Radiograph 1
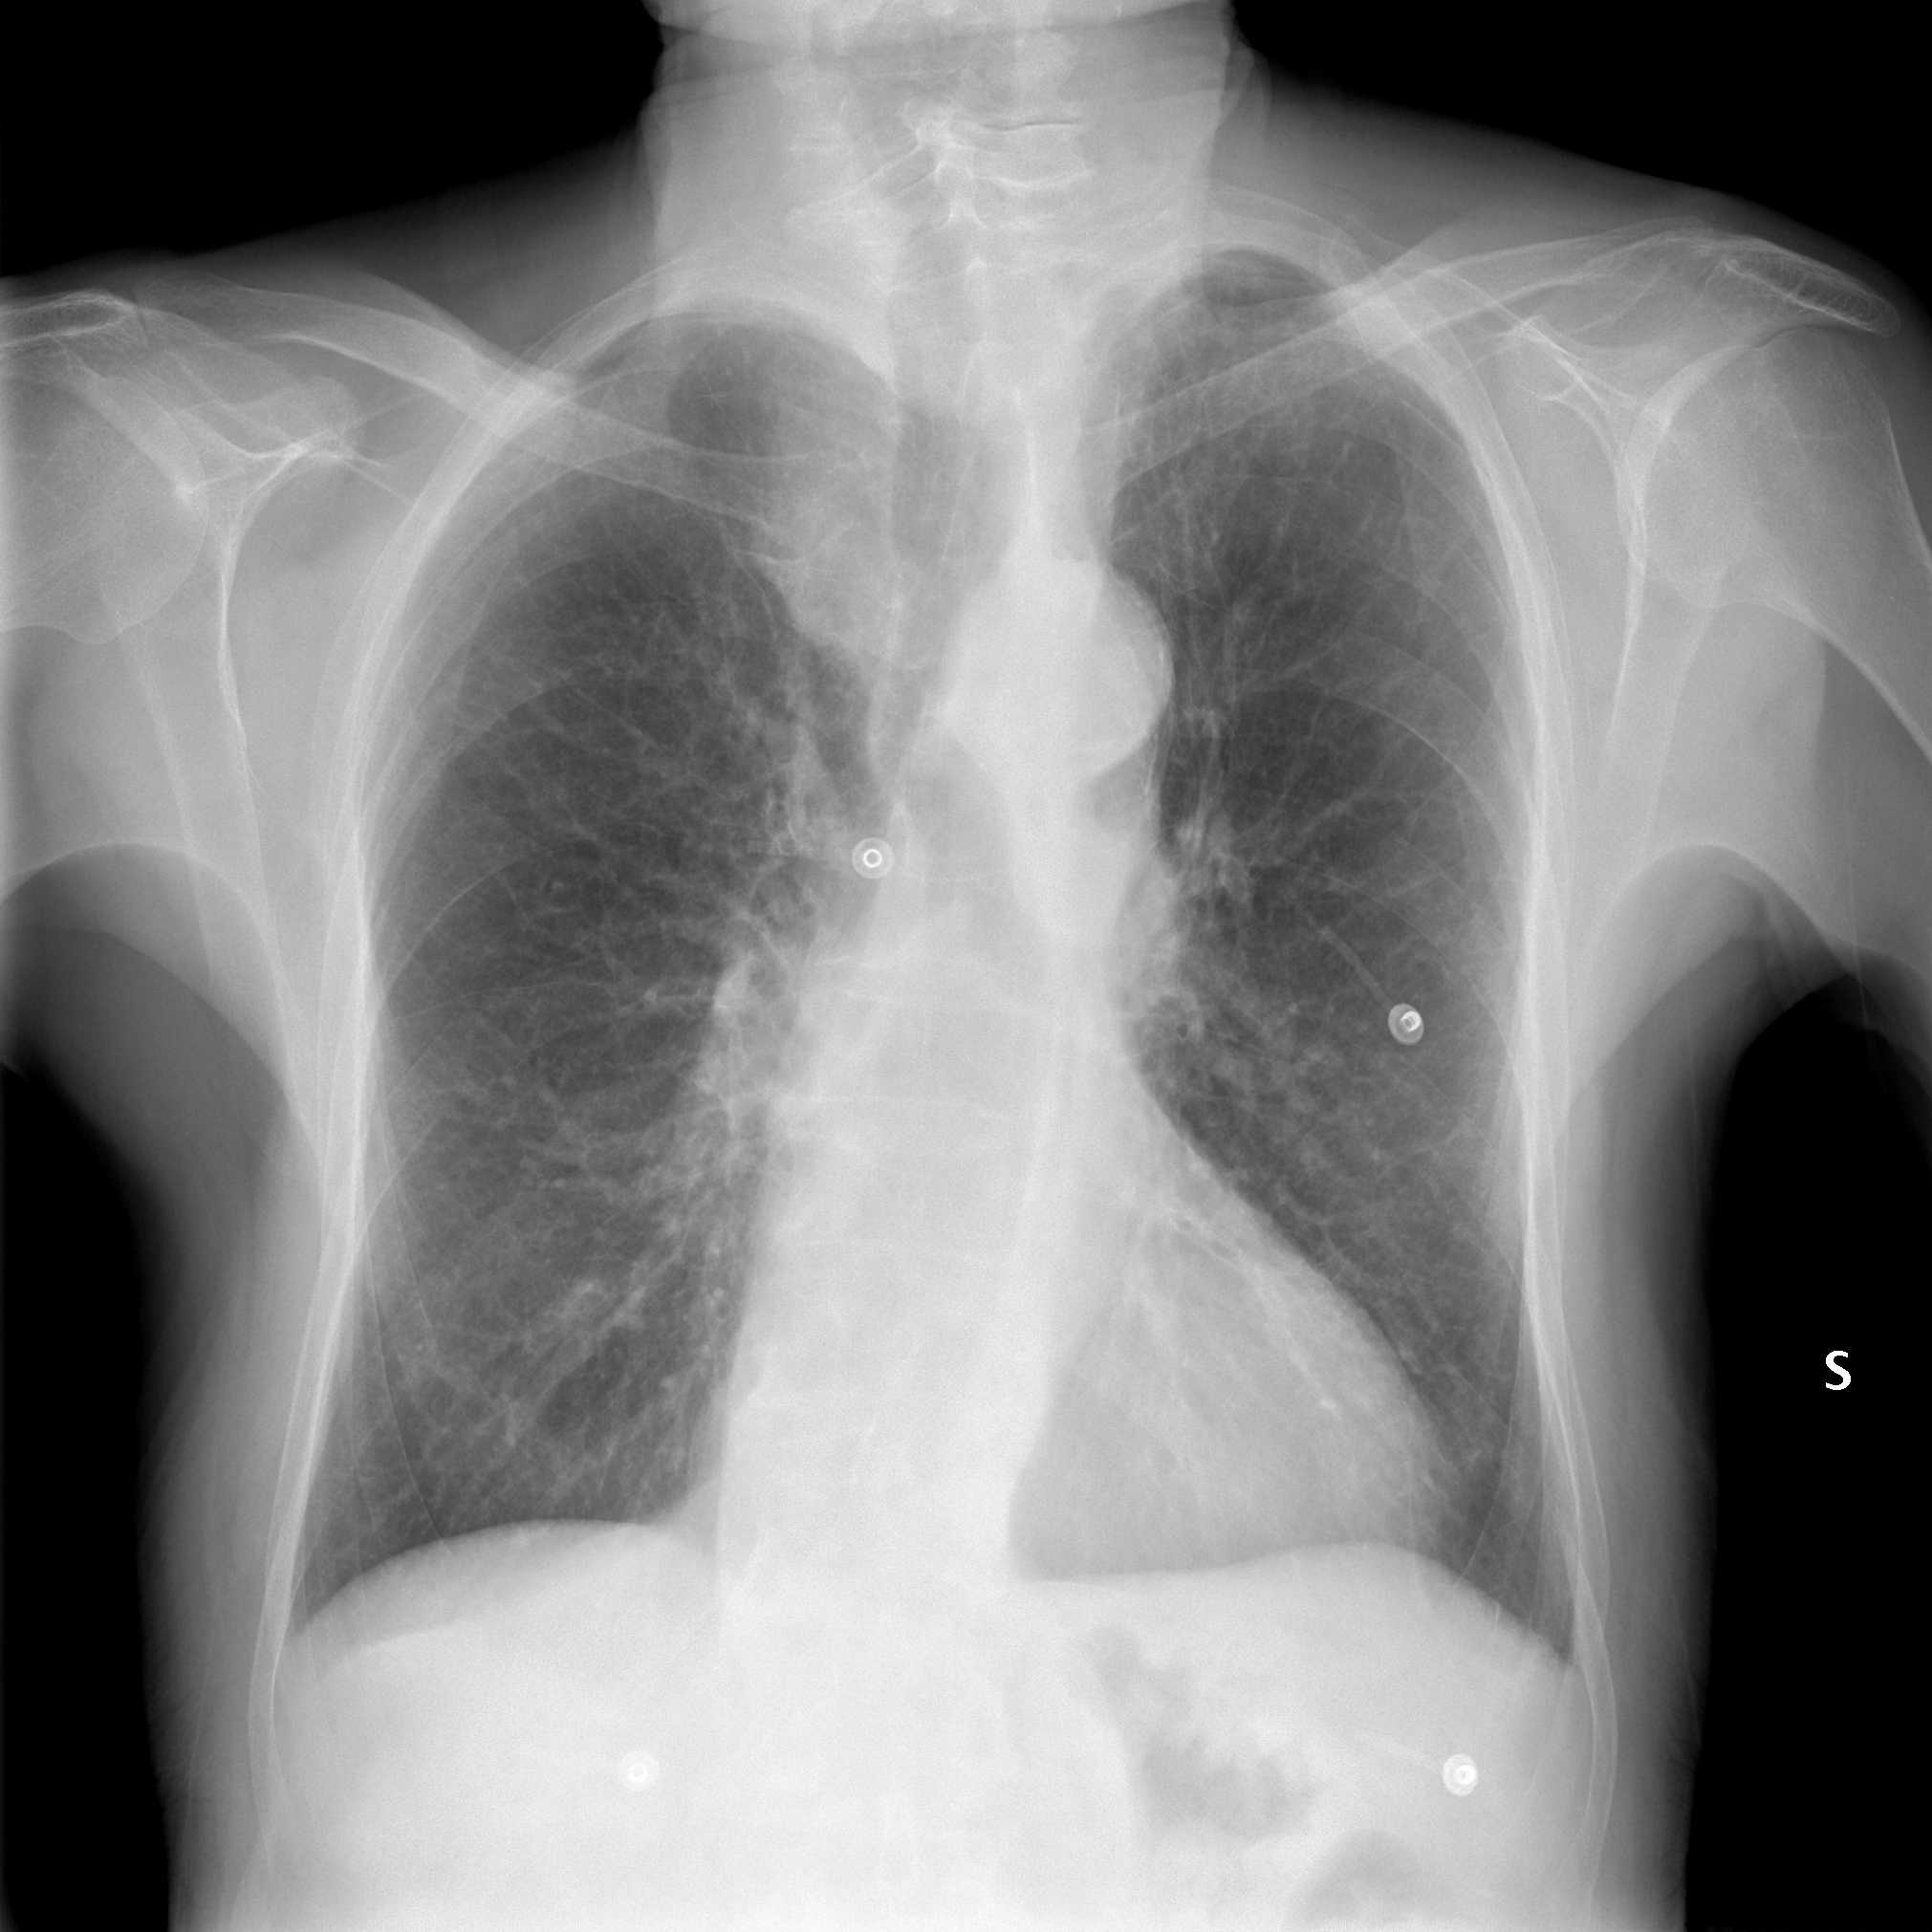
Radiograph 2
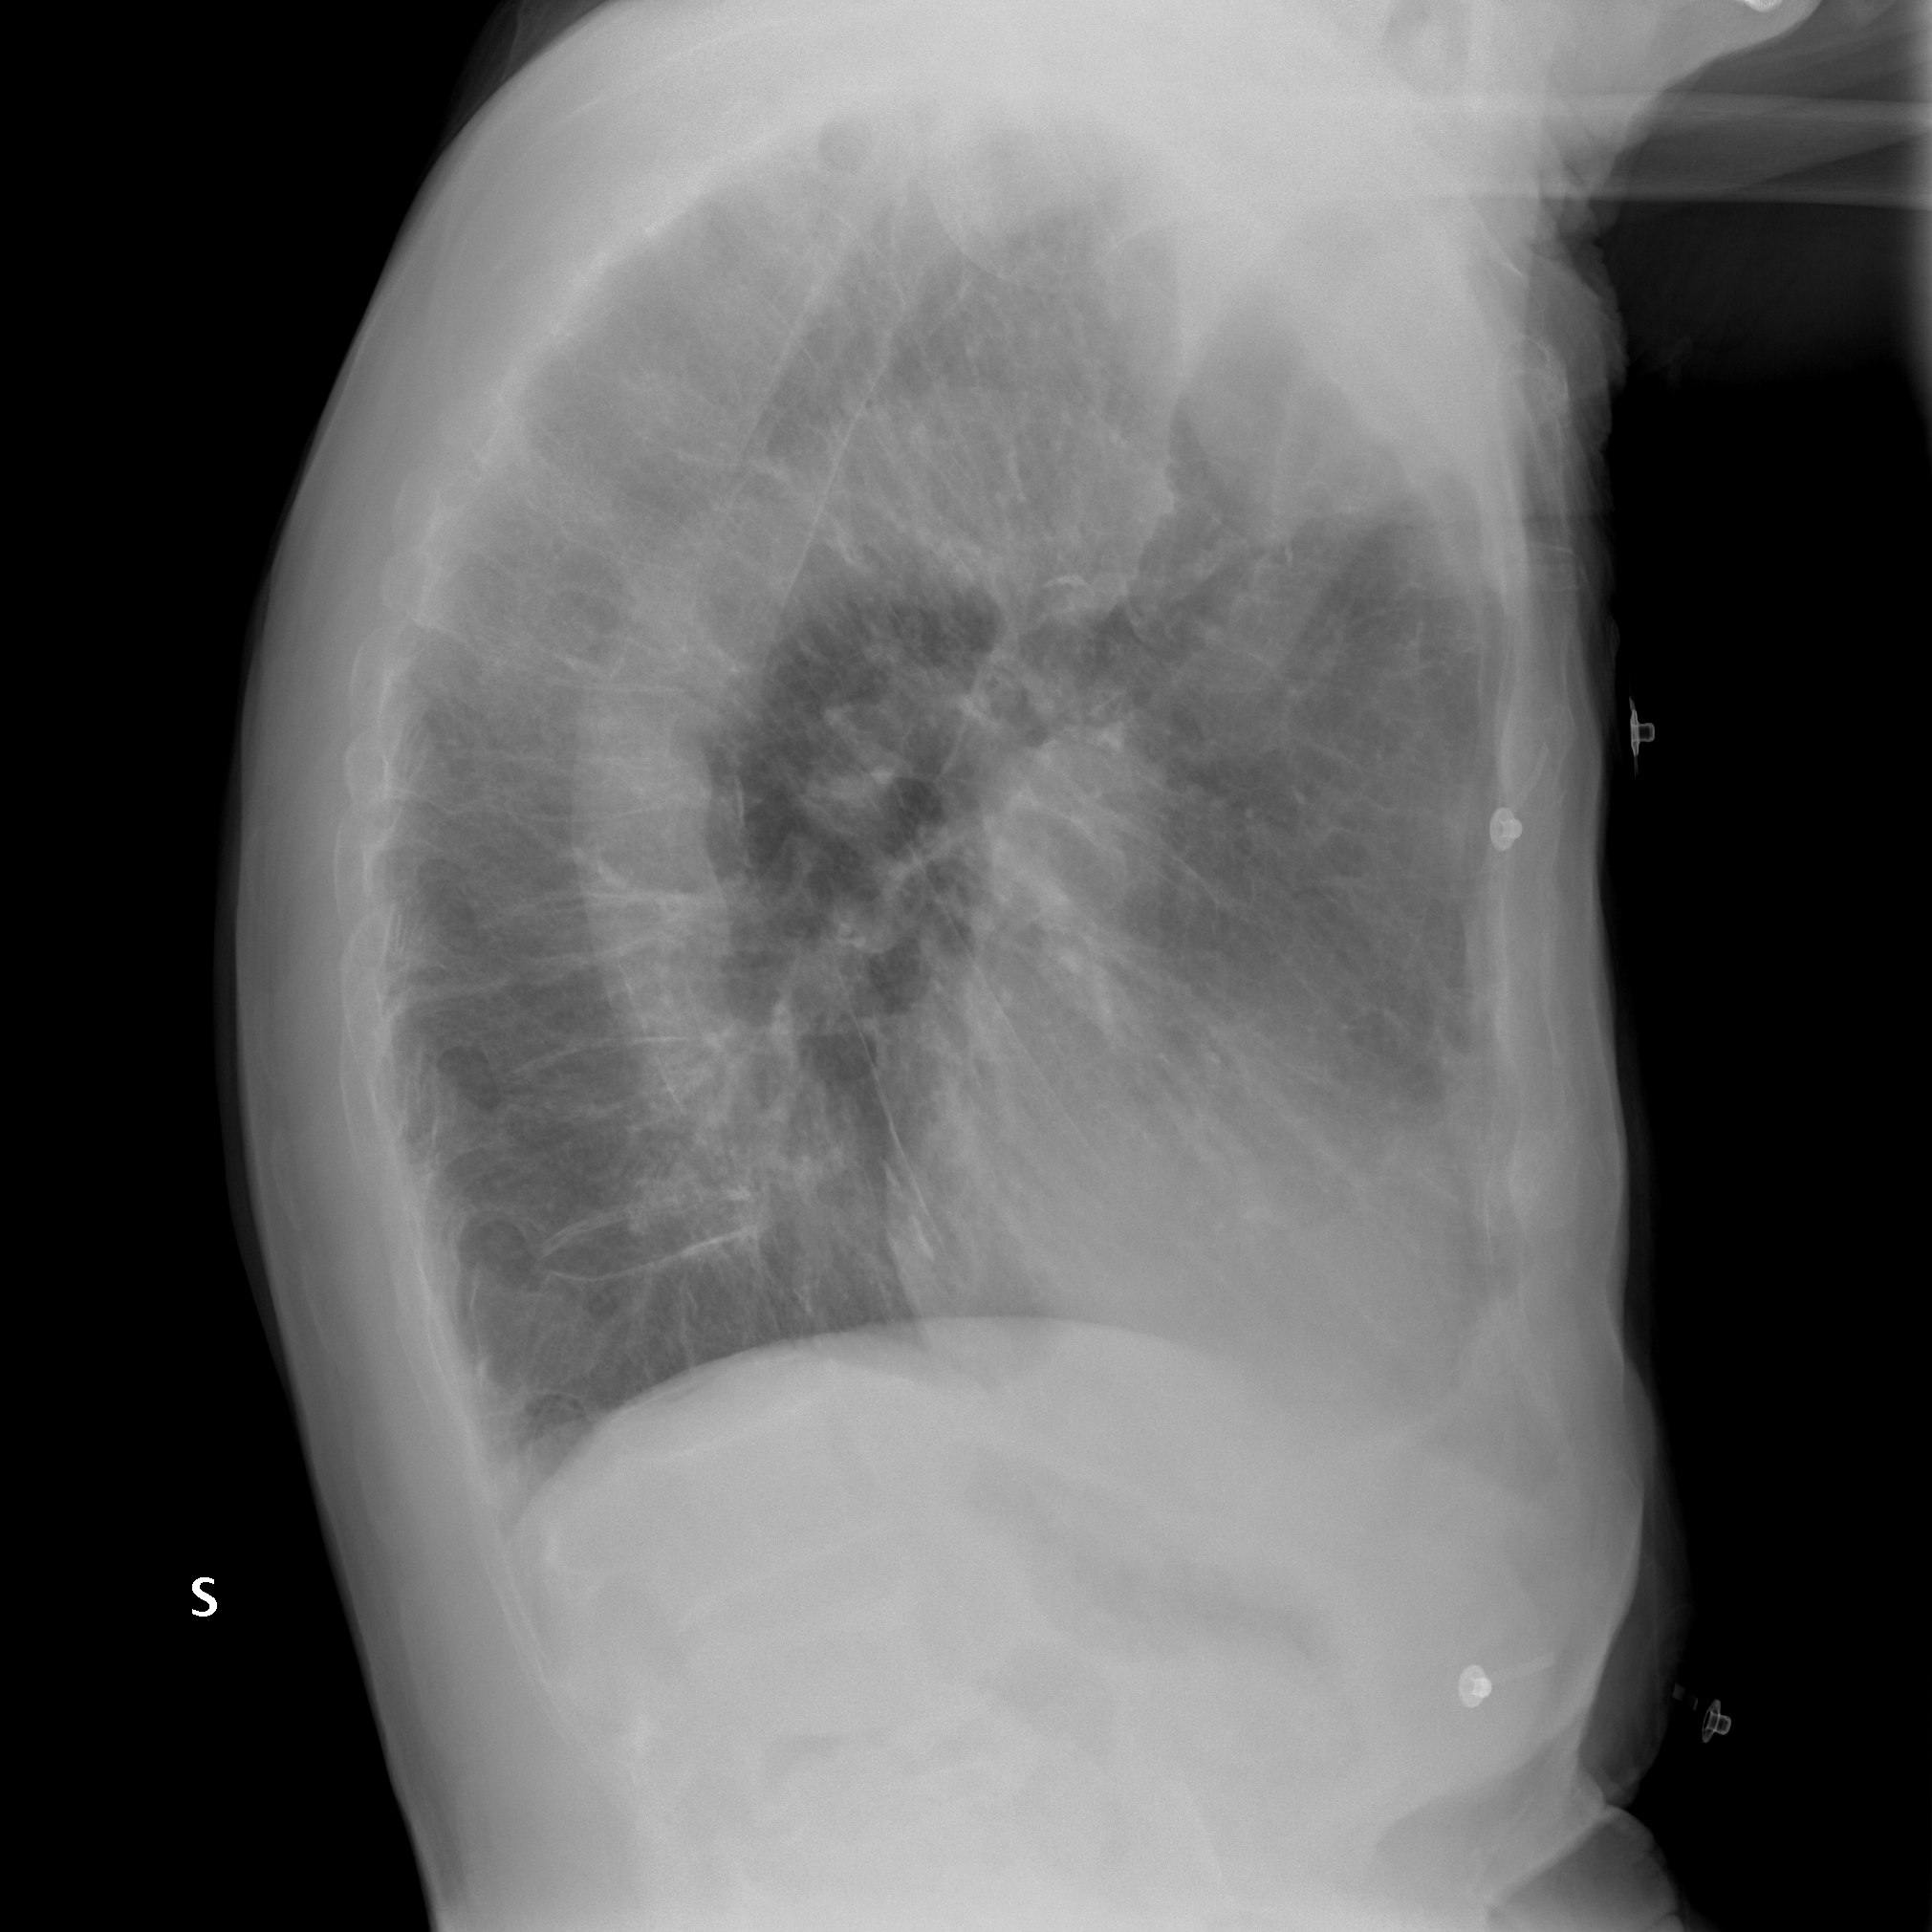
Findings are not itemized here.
Chest X-ray, two images: PA (Radiograph 1).
A nasopharyngeal swab did not detect SARS-CoV-2 in this patient.
No apparent lung abnormality was recorded.